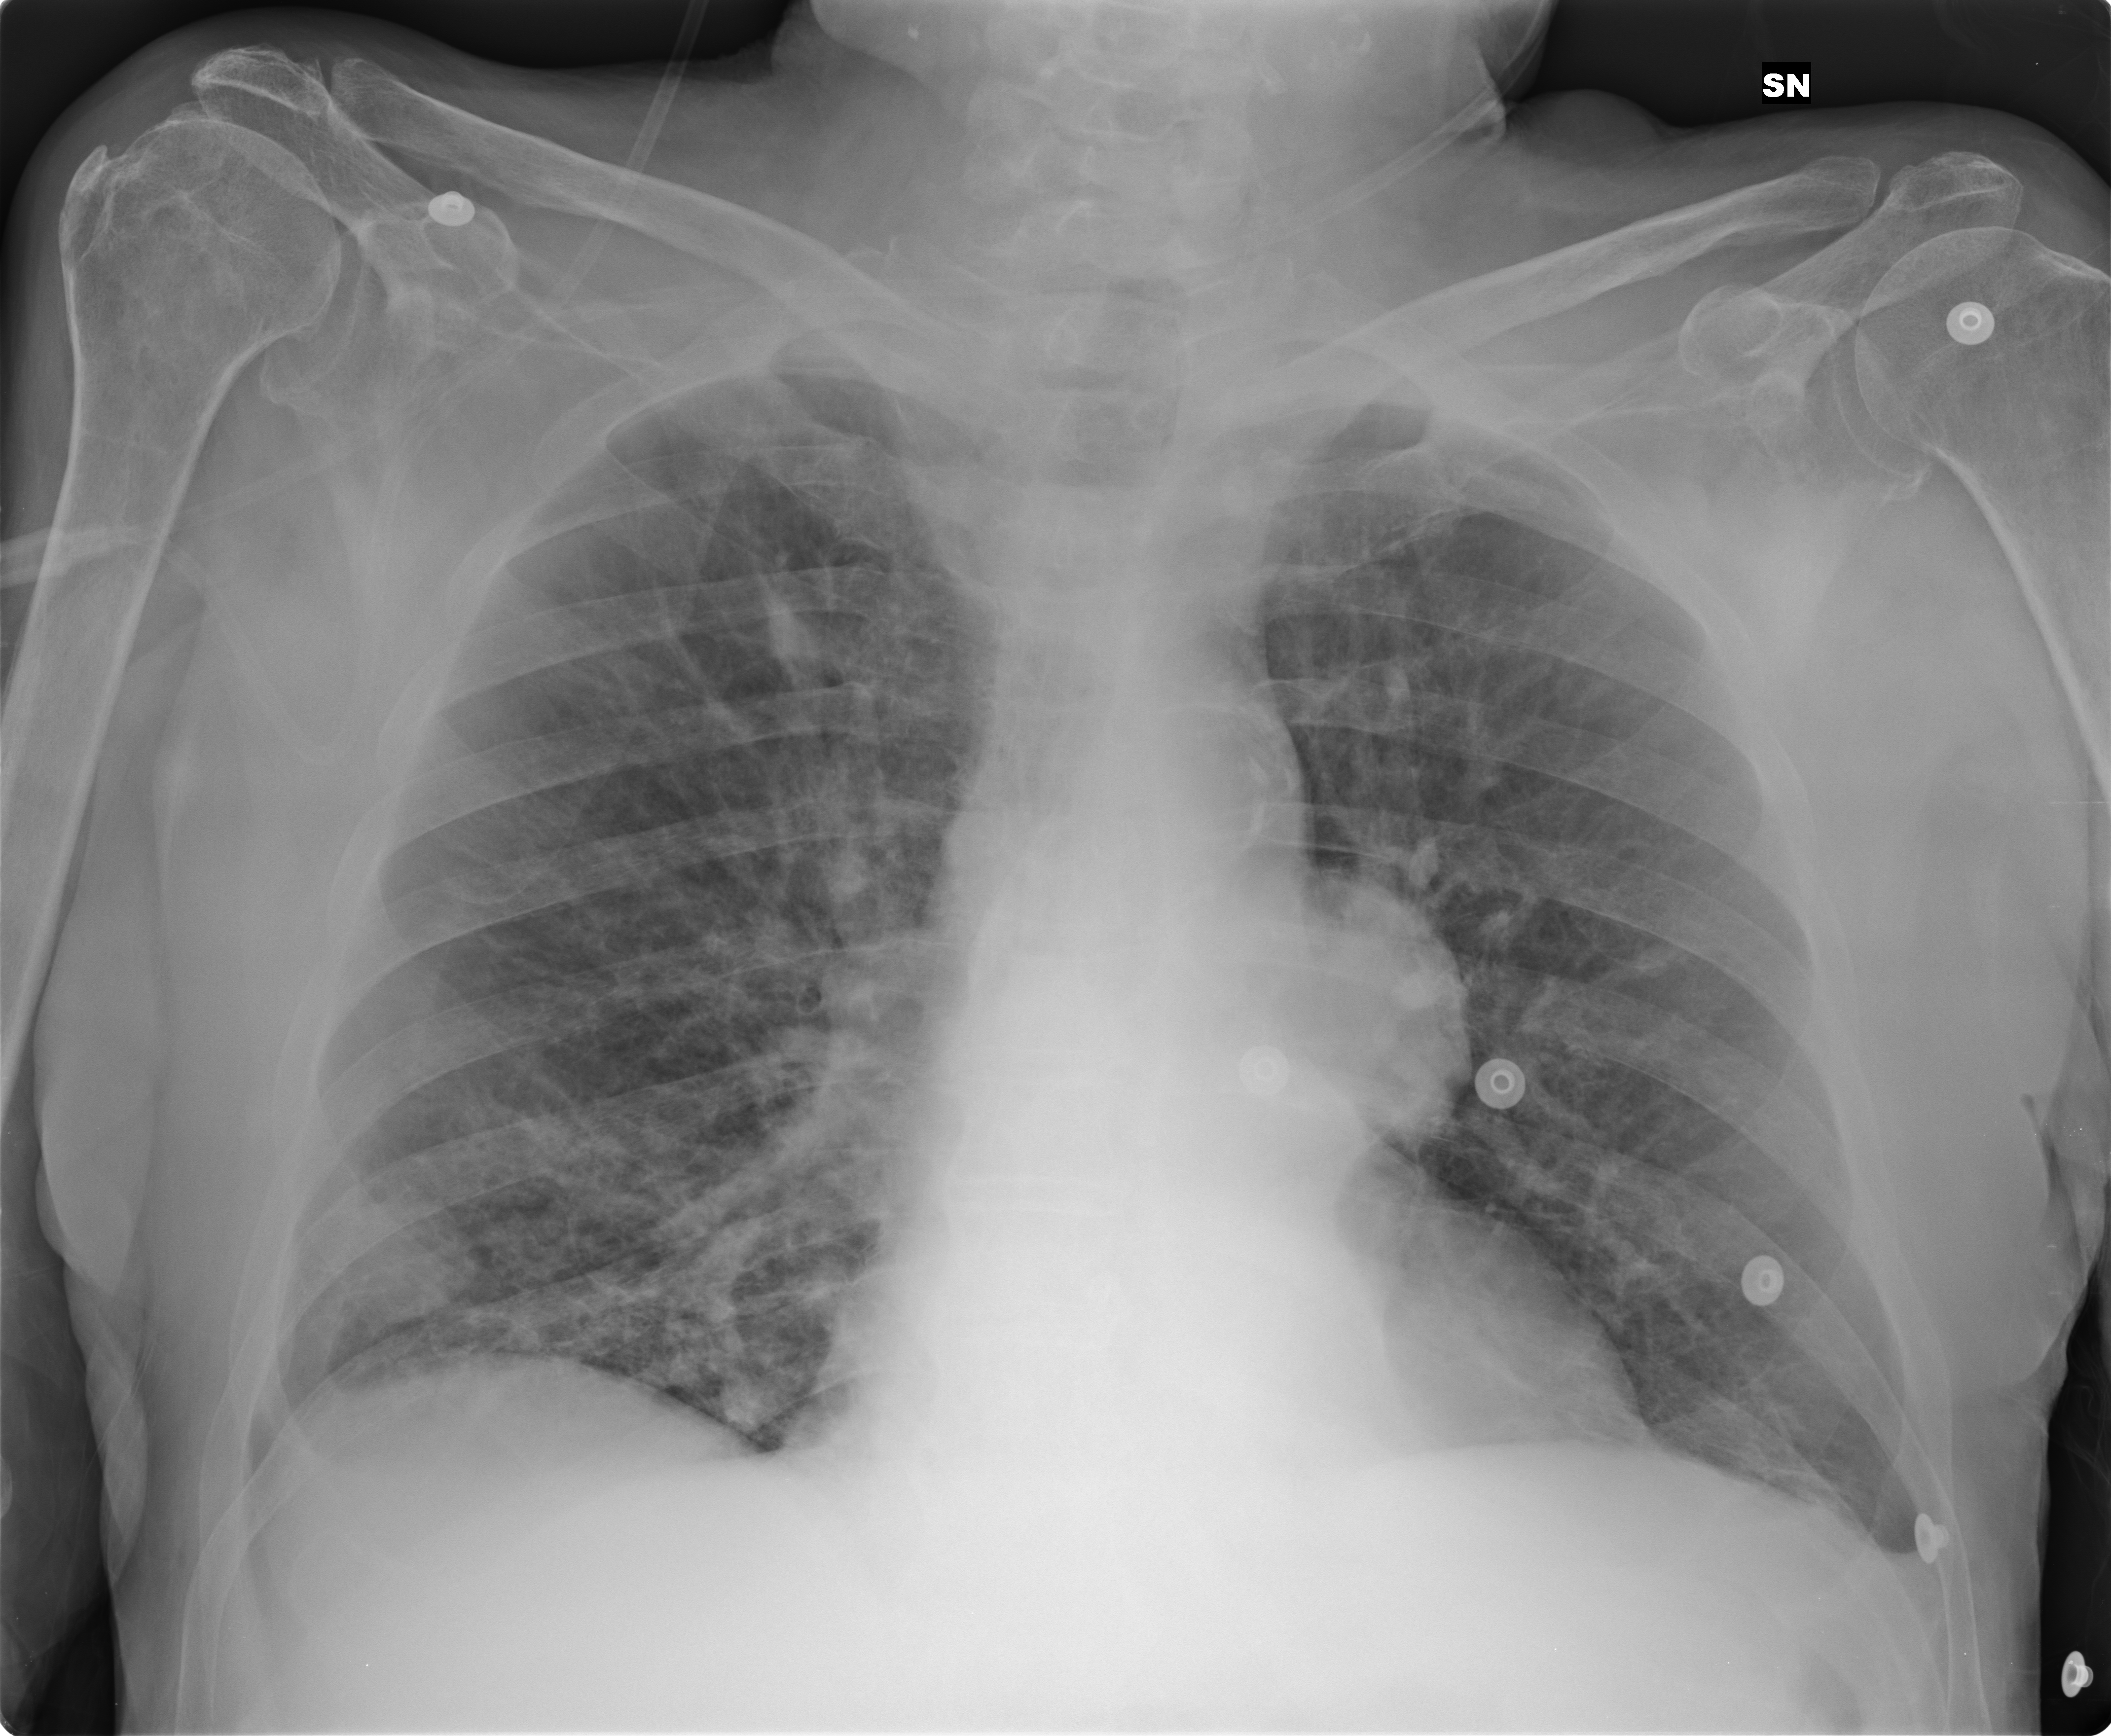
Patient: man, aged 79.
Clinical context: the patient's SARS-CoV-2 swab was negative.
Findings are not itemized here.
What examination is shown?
Examination: chest radiograph.
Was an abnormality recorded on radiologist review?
No. The radiologists saw no apparent lung abnormality.